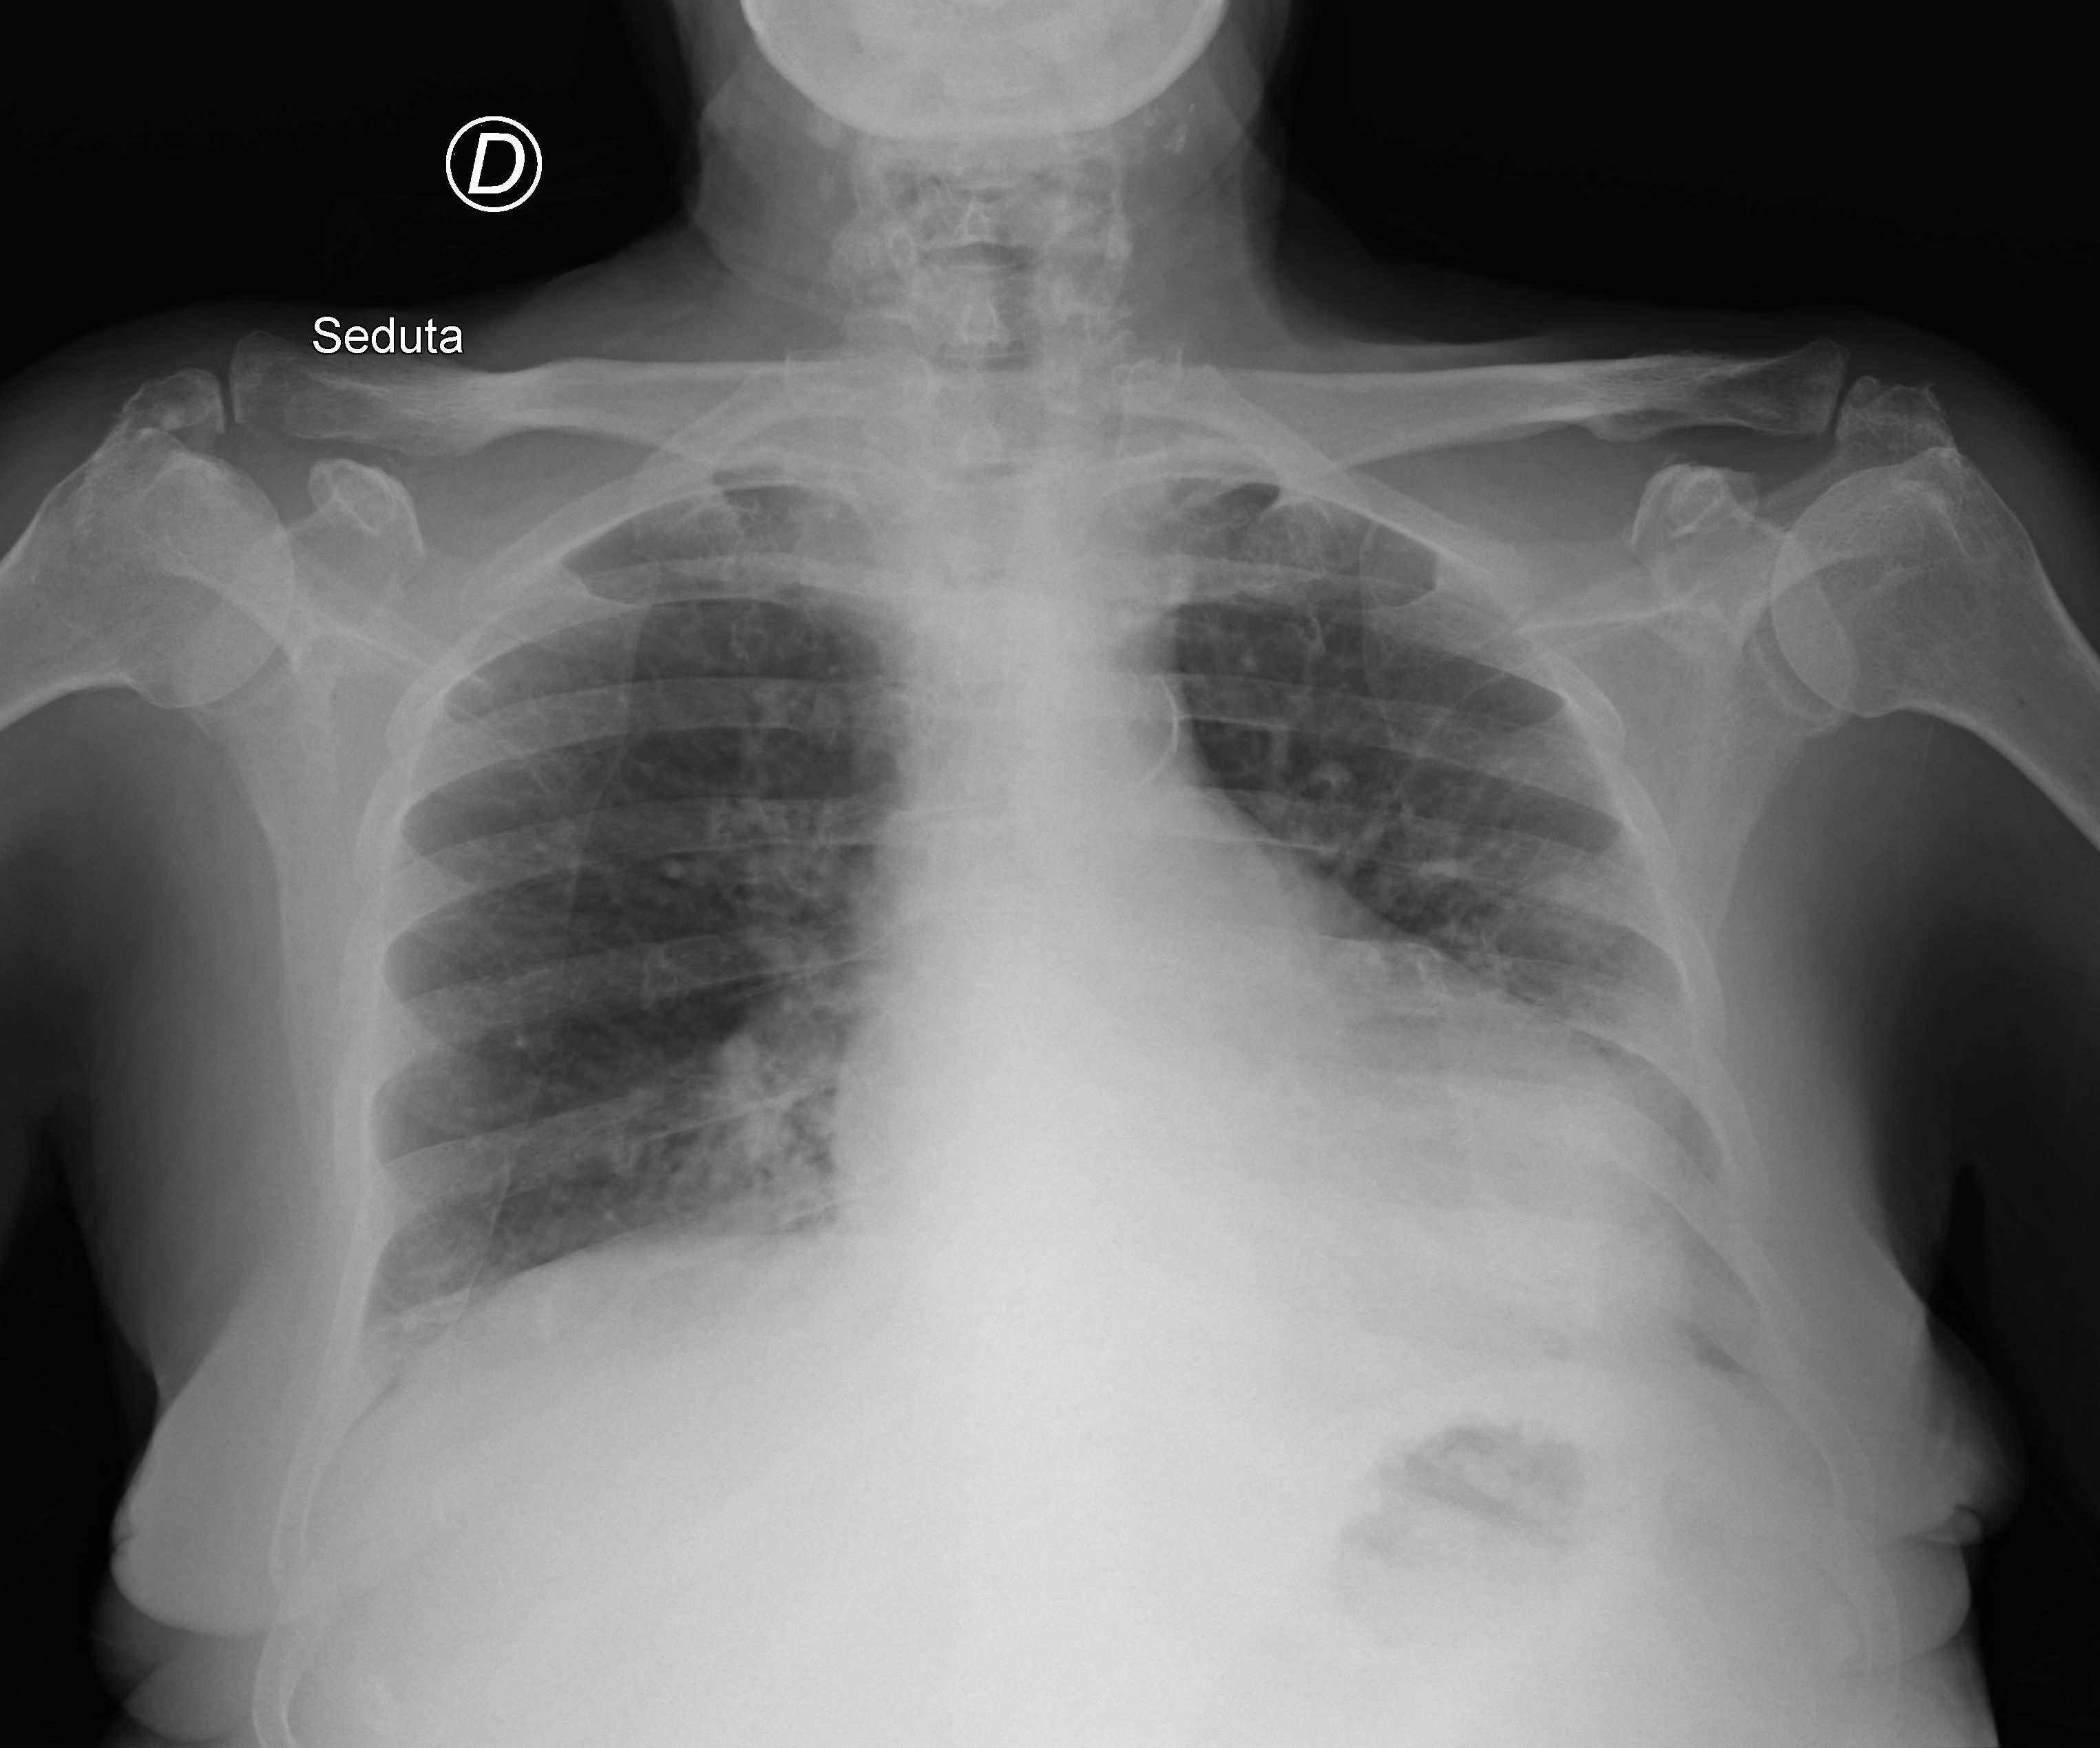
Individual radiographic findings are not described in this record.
Plain film of the chest, AP view.
SARS-CoV-2 swab:
Negative.